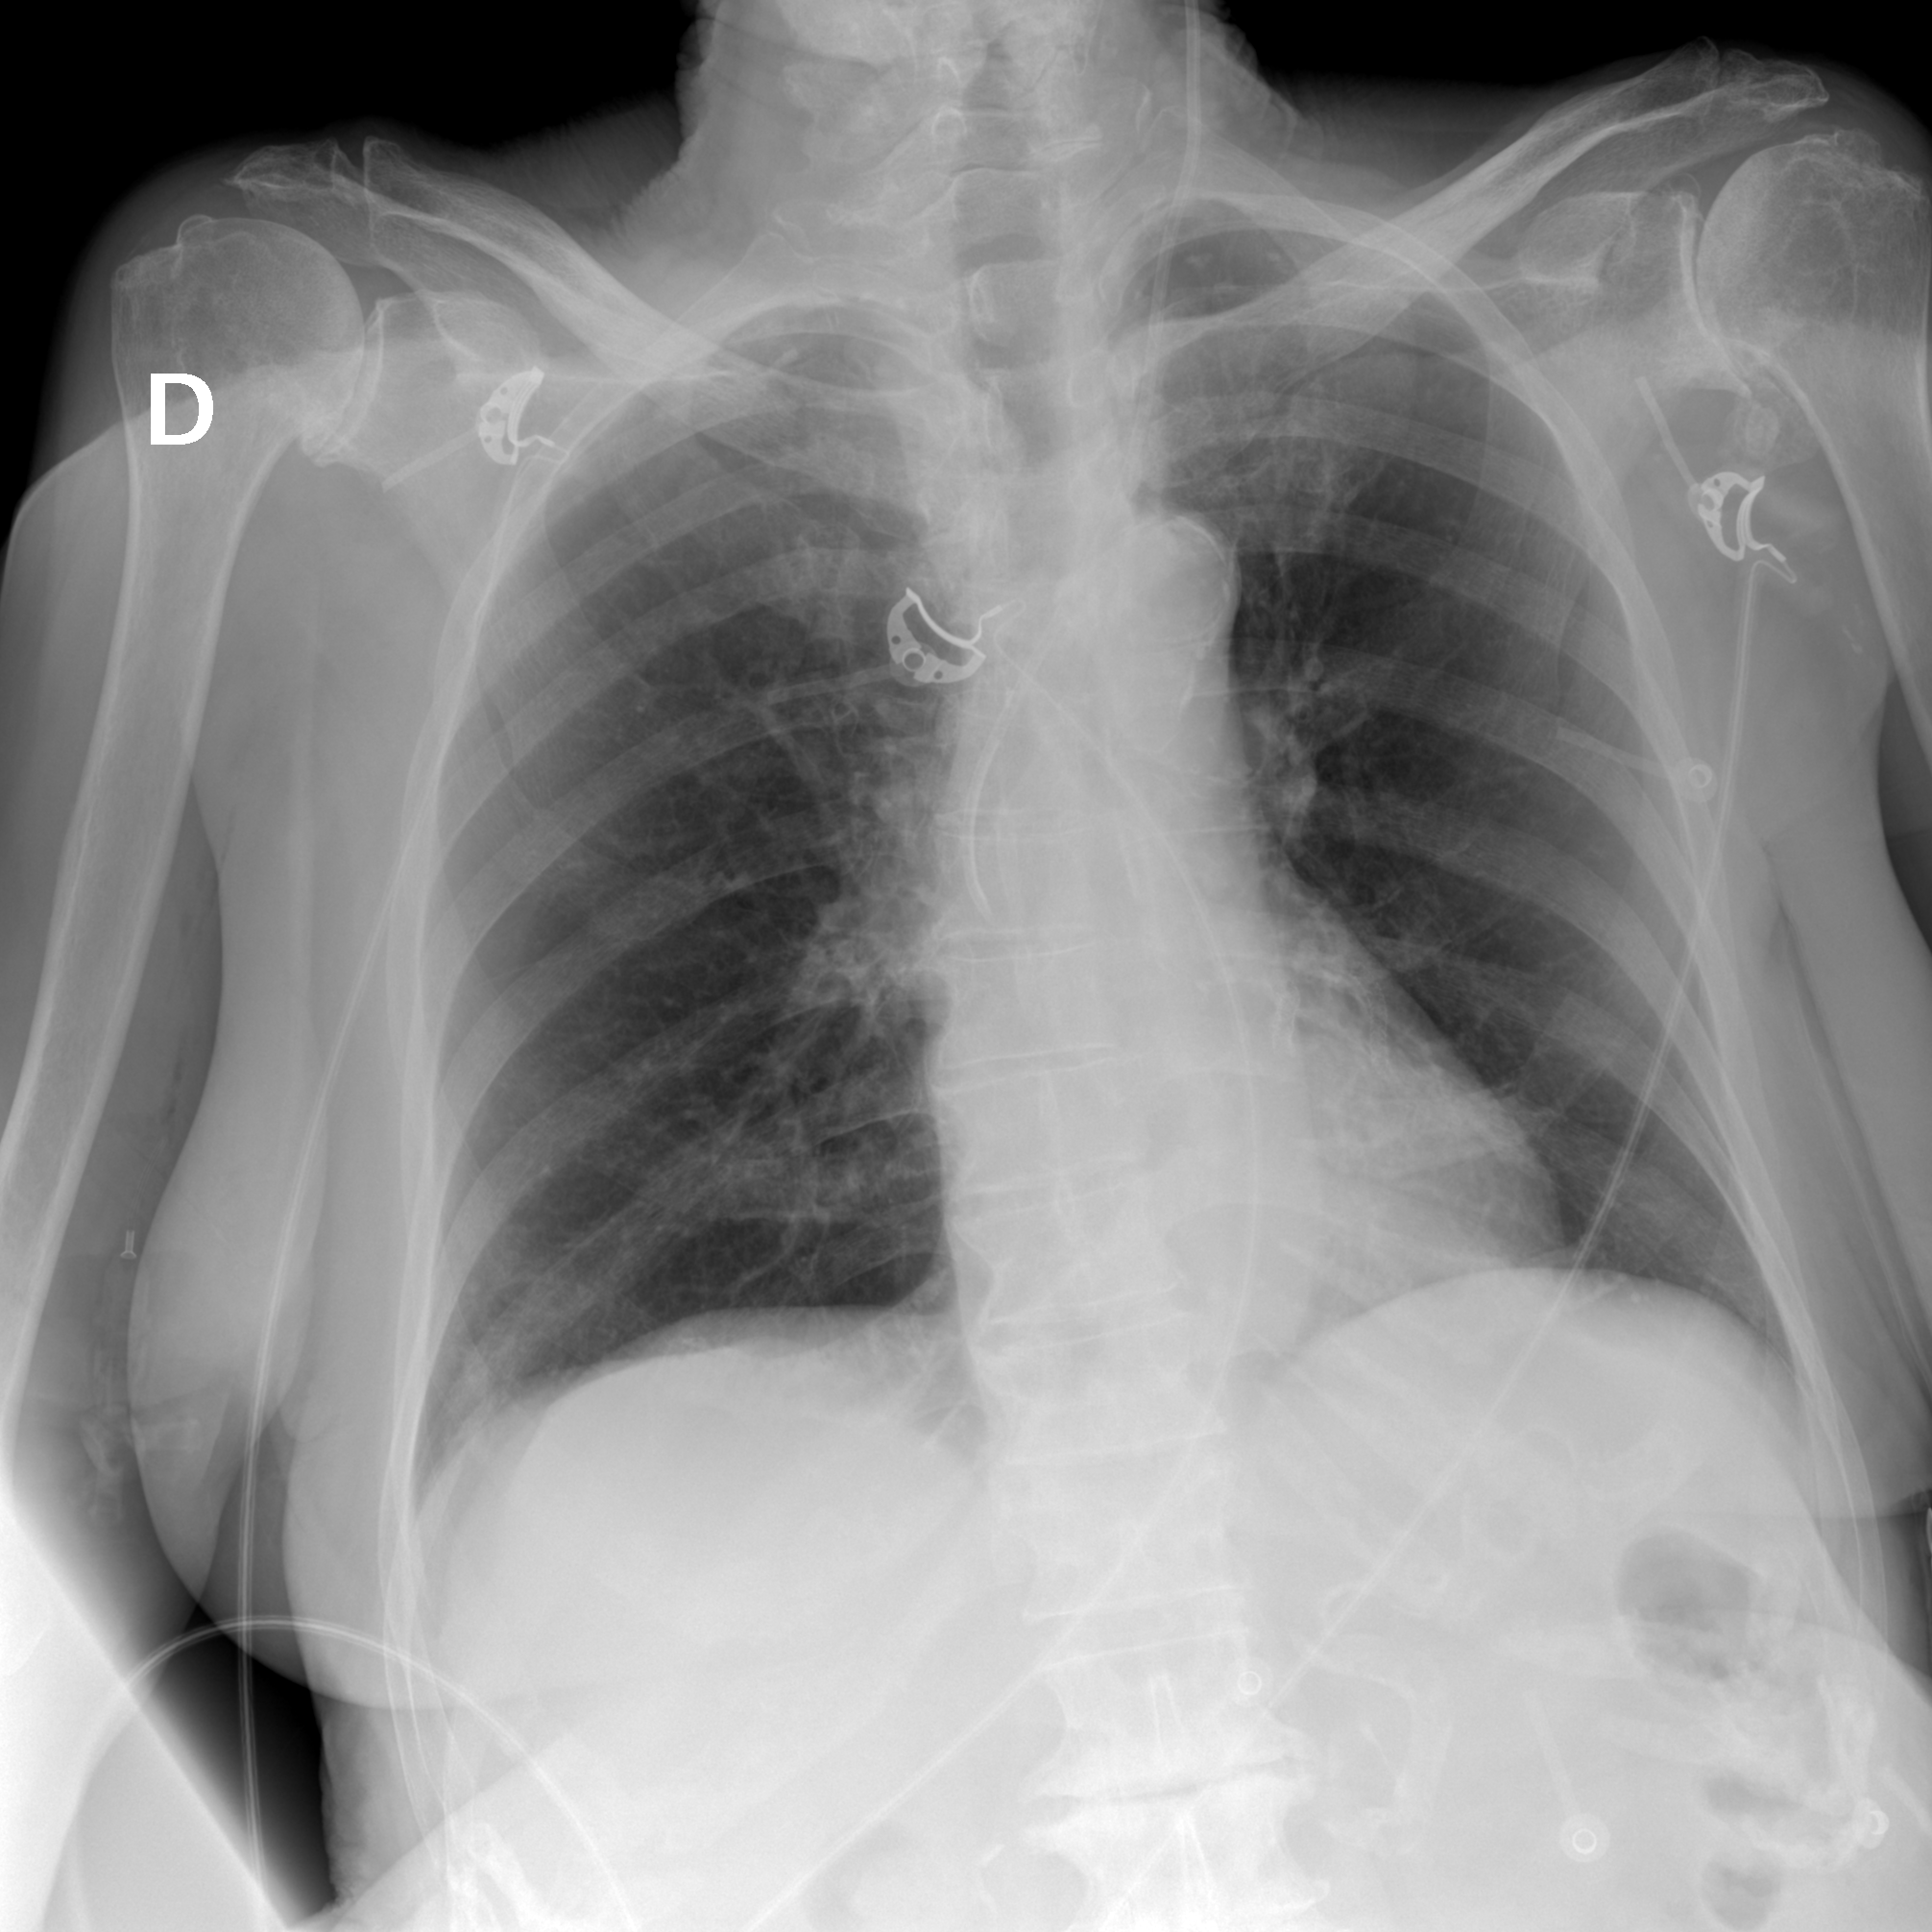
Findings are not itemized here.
{
  "study": "CXR",
  "view": "anteroposterior (AP)",
  "sars_cov_2_swab": "positive (virus detected)"
}